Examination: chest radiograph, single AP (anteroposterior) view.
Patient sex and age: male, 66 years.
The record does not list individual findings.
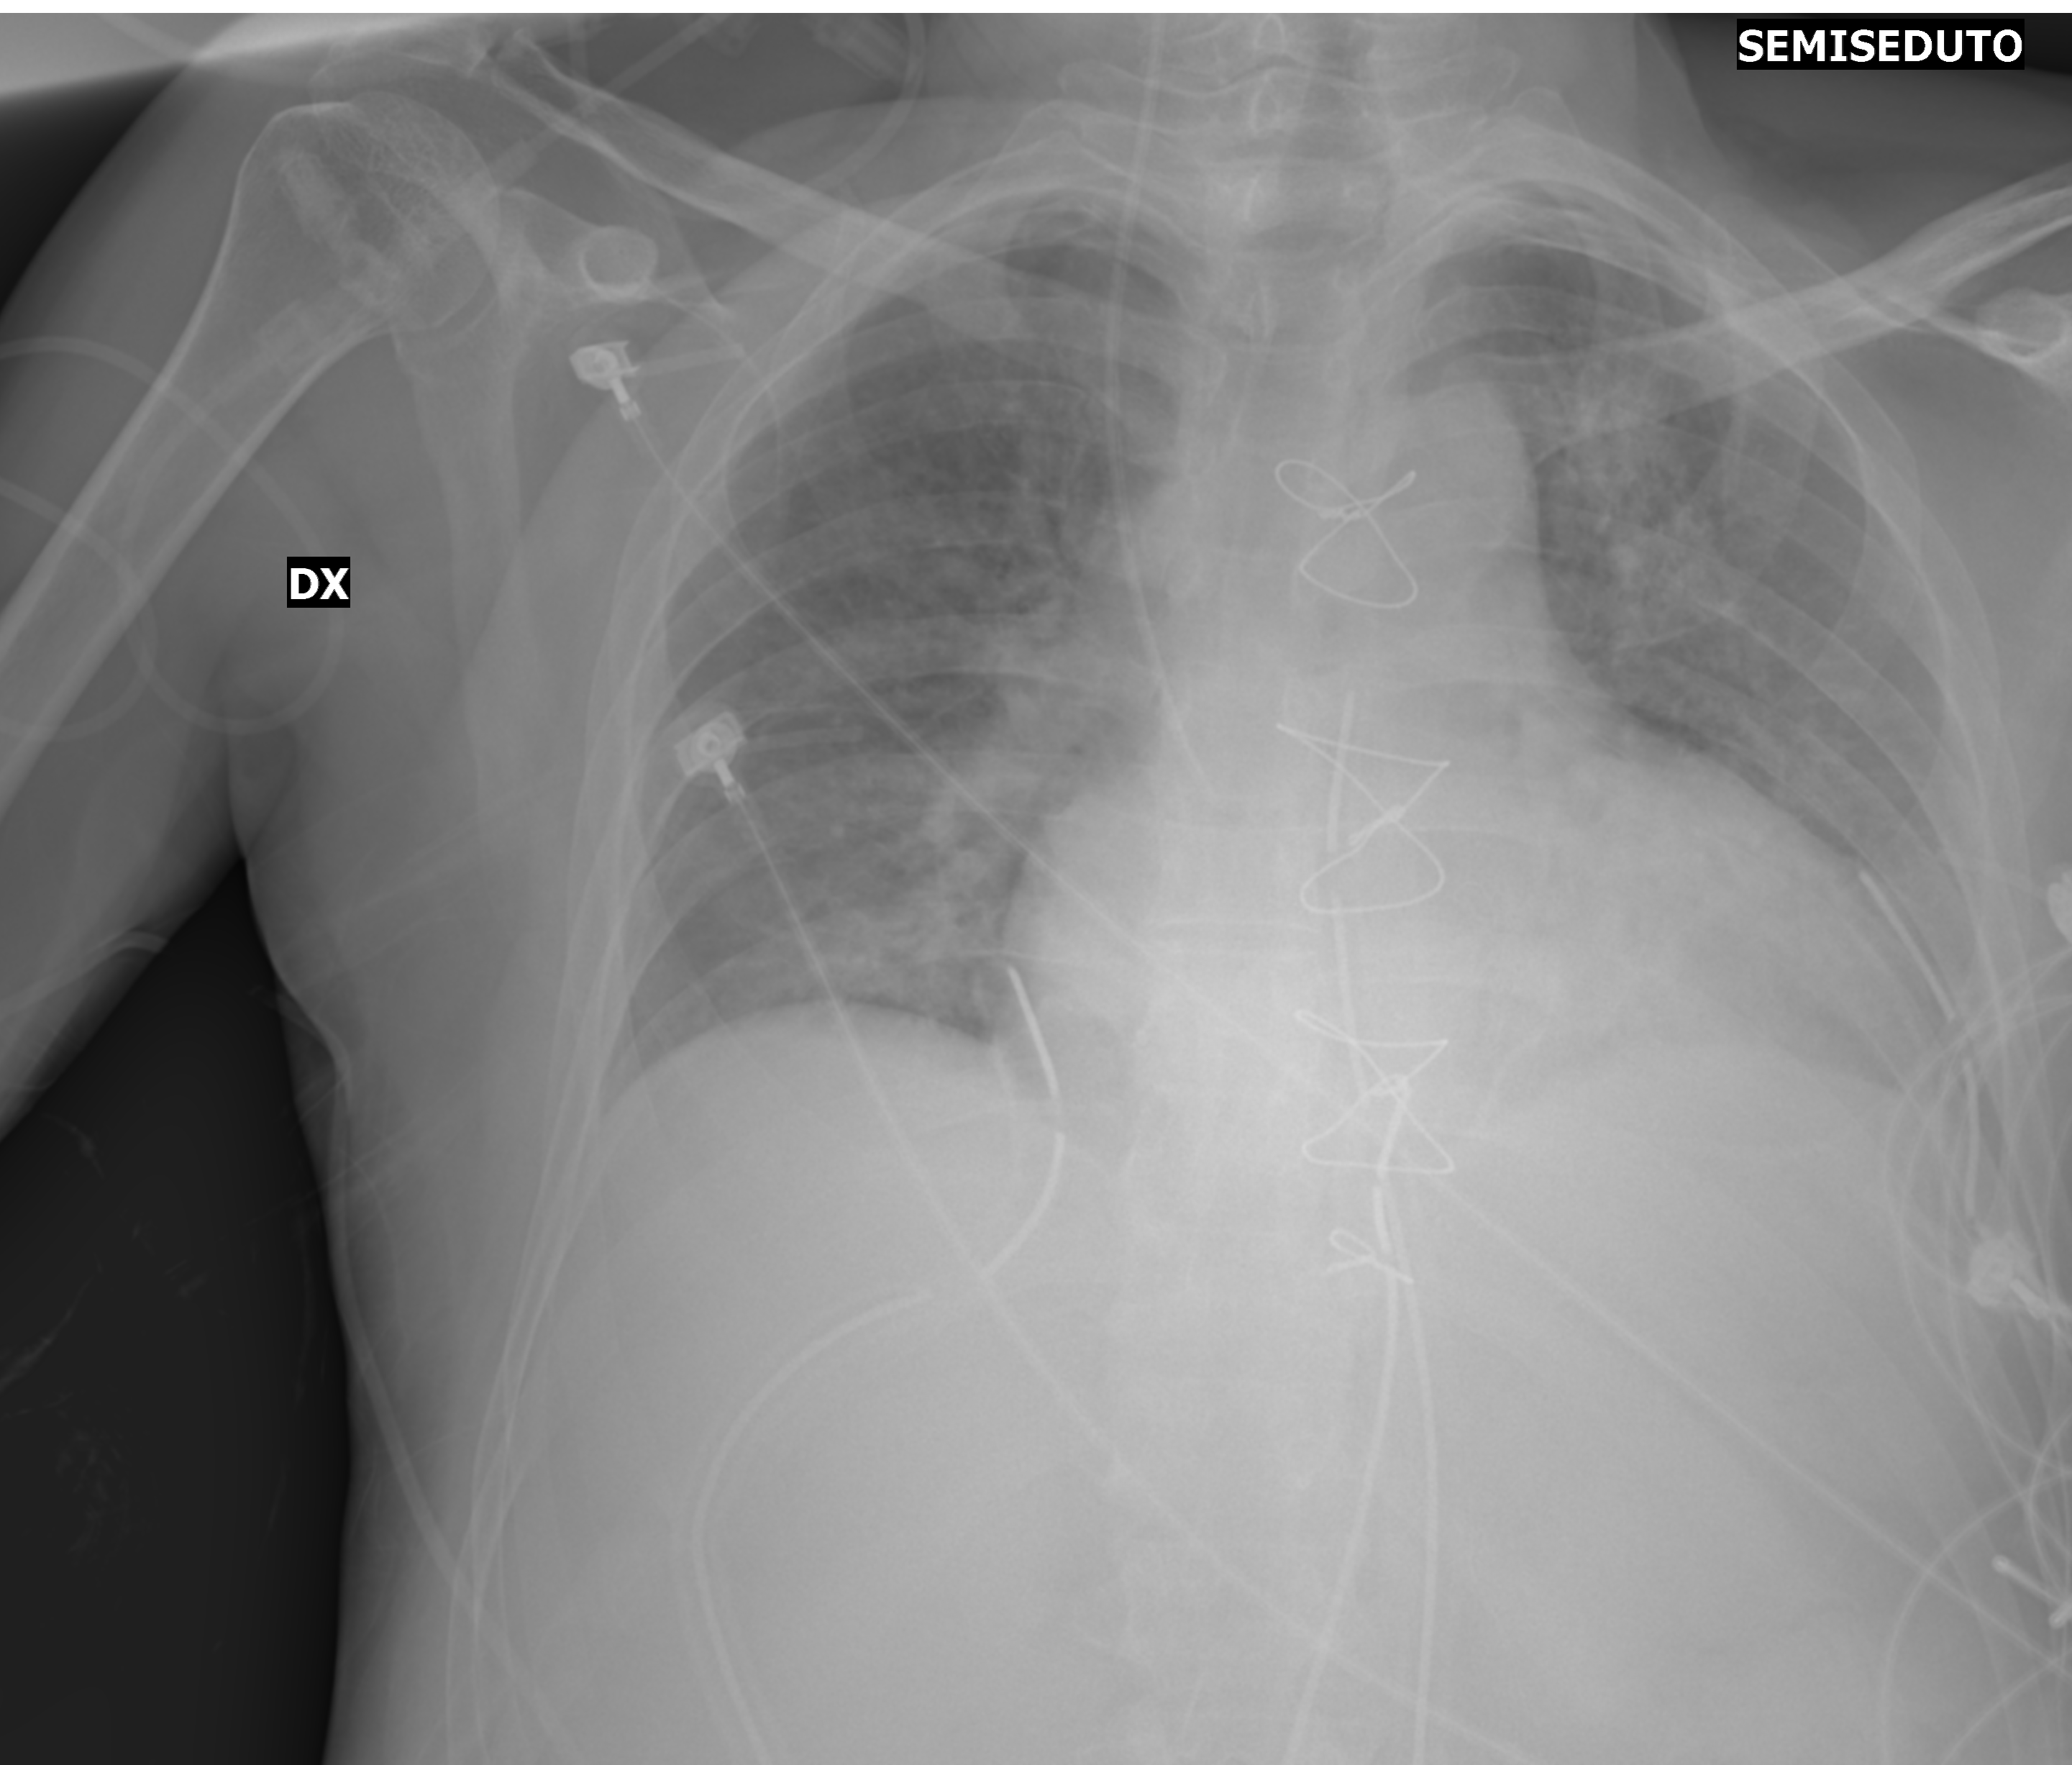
LABORATORY (SARS-CoV-2, nasopharyngeal swab):
Positive.